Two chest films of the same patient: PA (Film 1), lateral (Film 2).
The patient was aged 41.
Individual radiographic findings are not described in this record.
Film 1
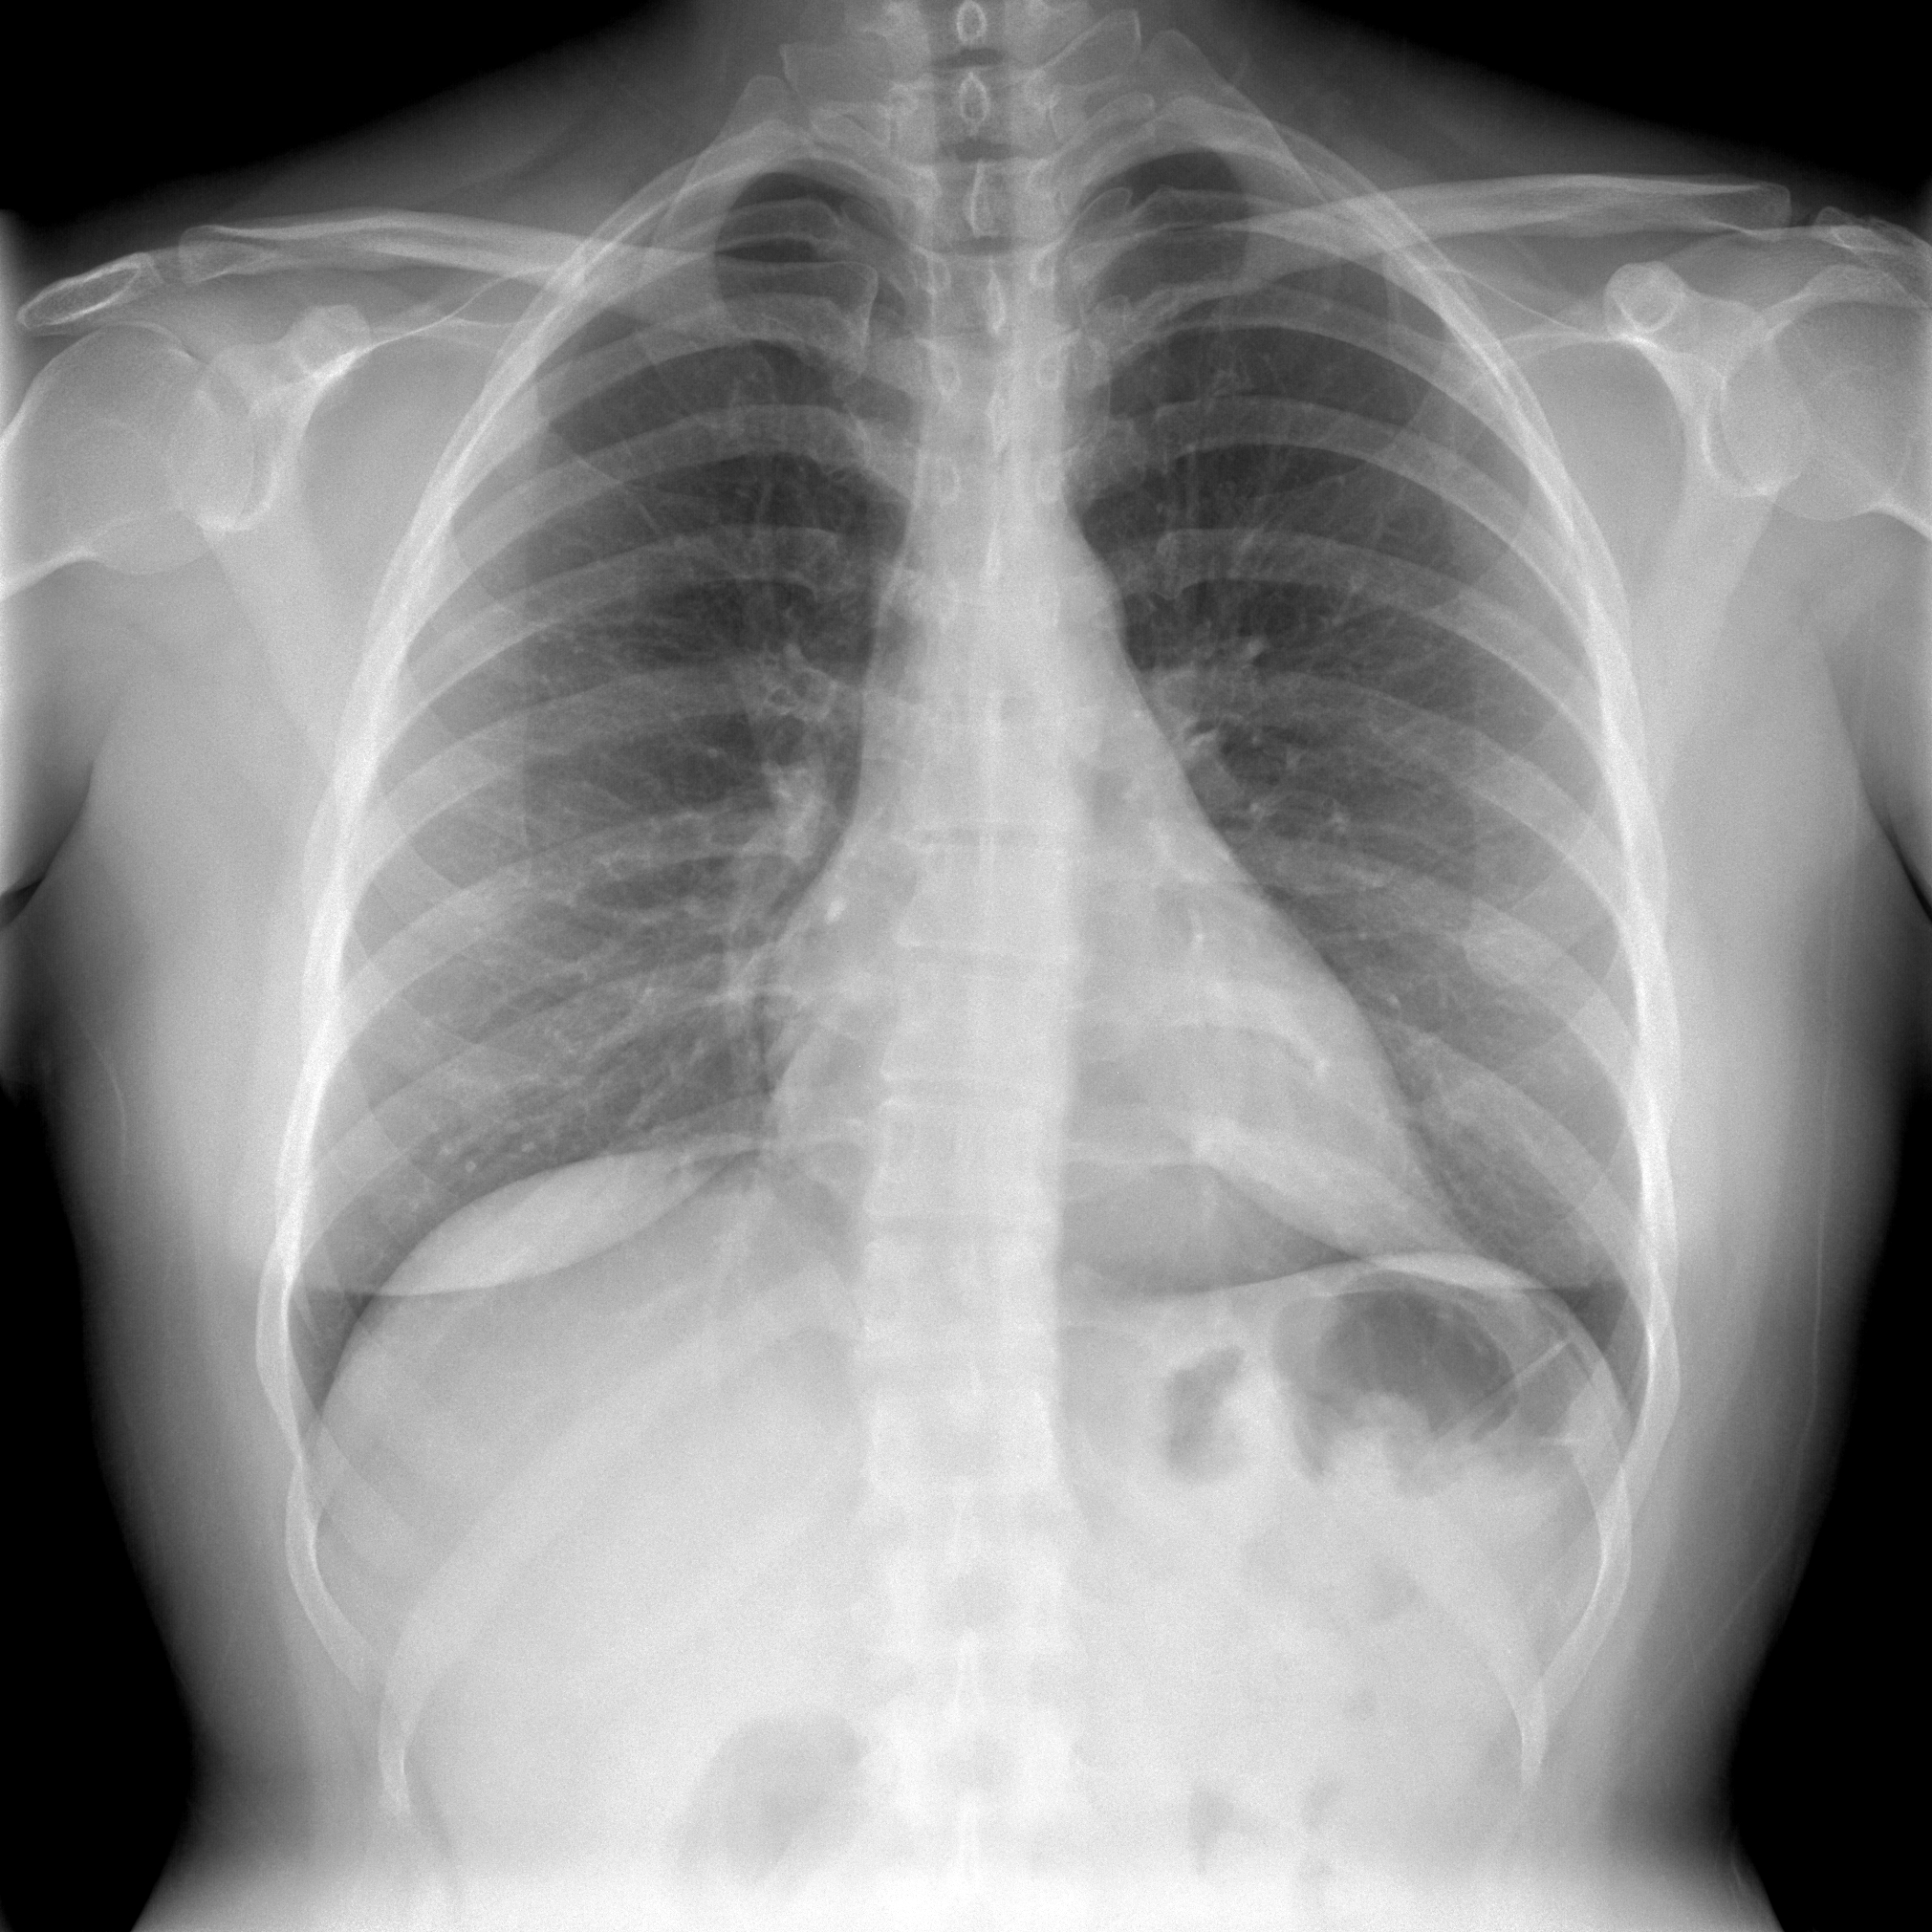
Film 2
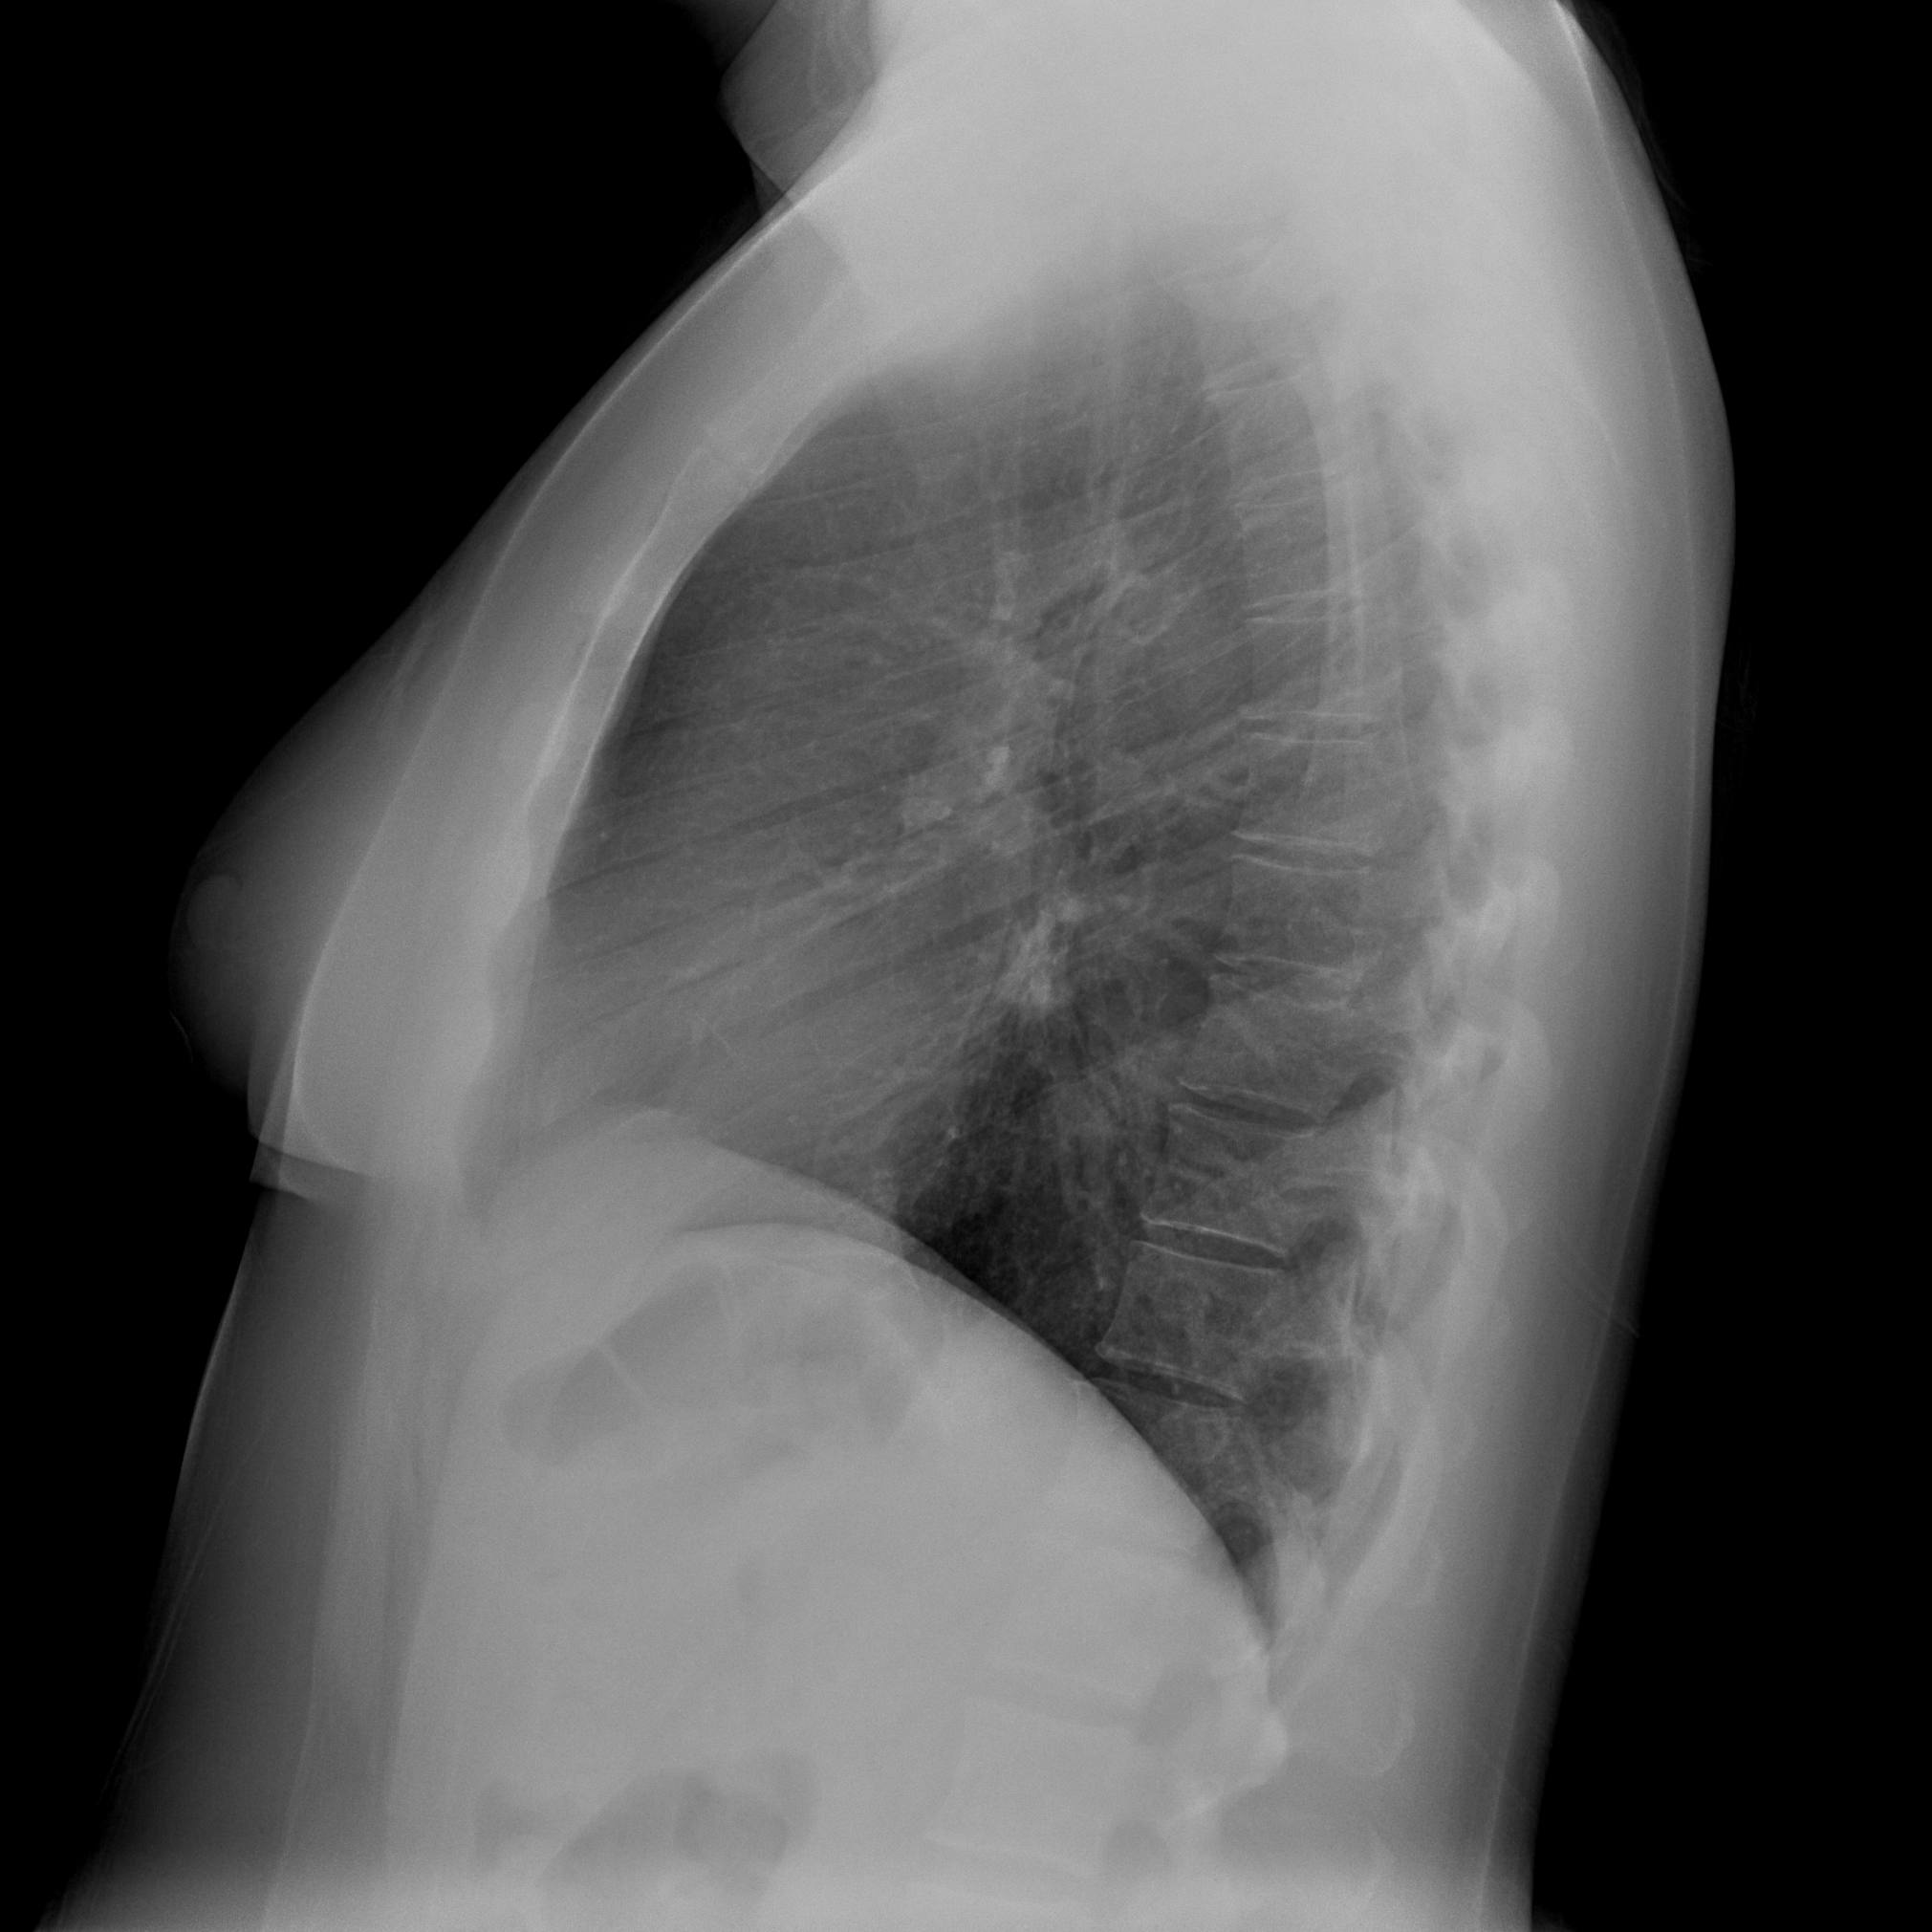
{
  "patient_sex": "female",
  "sars_cov_2_swab": "positive (virus detected)",
  "finding_label": "no apparent lung finding recorded"
}